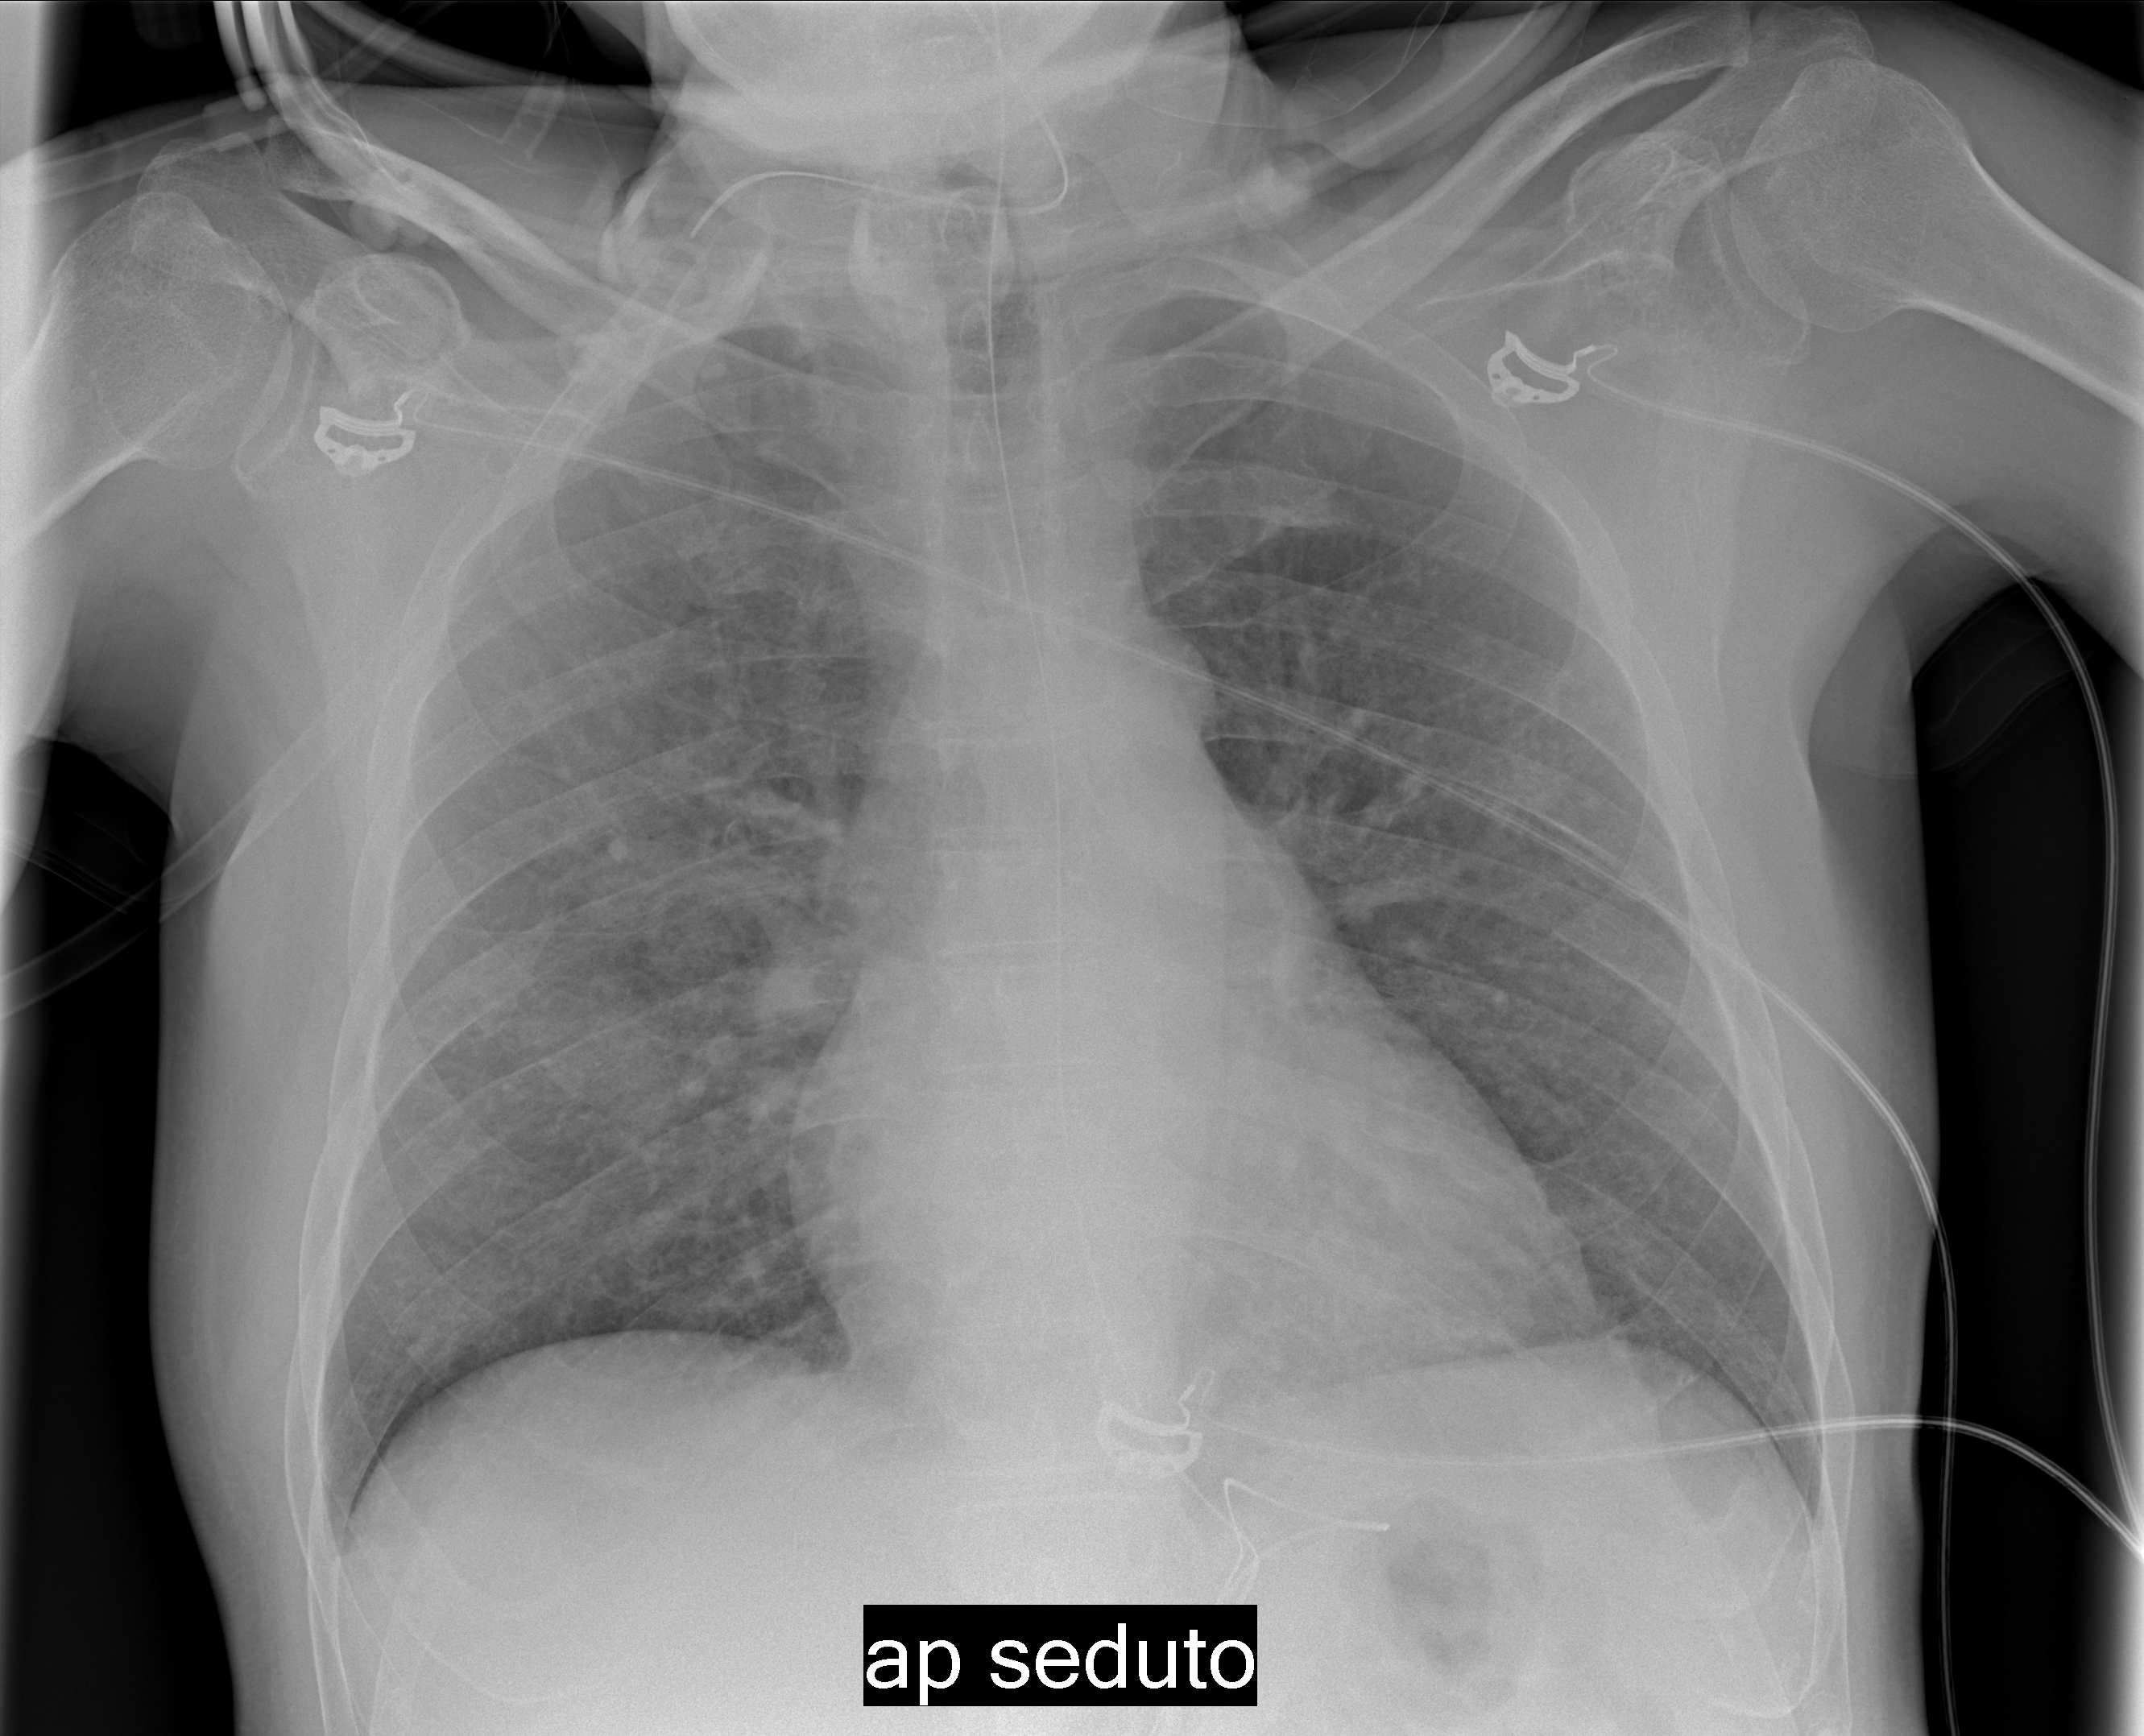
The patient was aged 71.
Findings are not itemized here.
This is a radiograph of the chest.
Laboratory testing of a nasopharyngeal swab was positive for SARS-CoV-2.
The examination was labelled abnormal by radiologists.